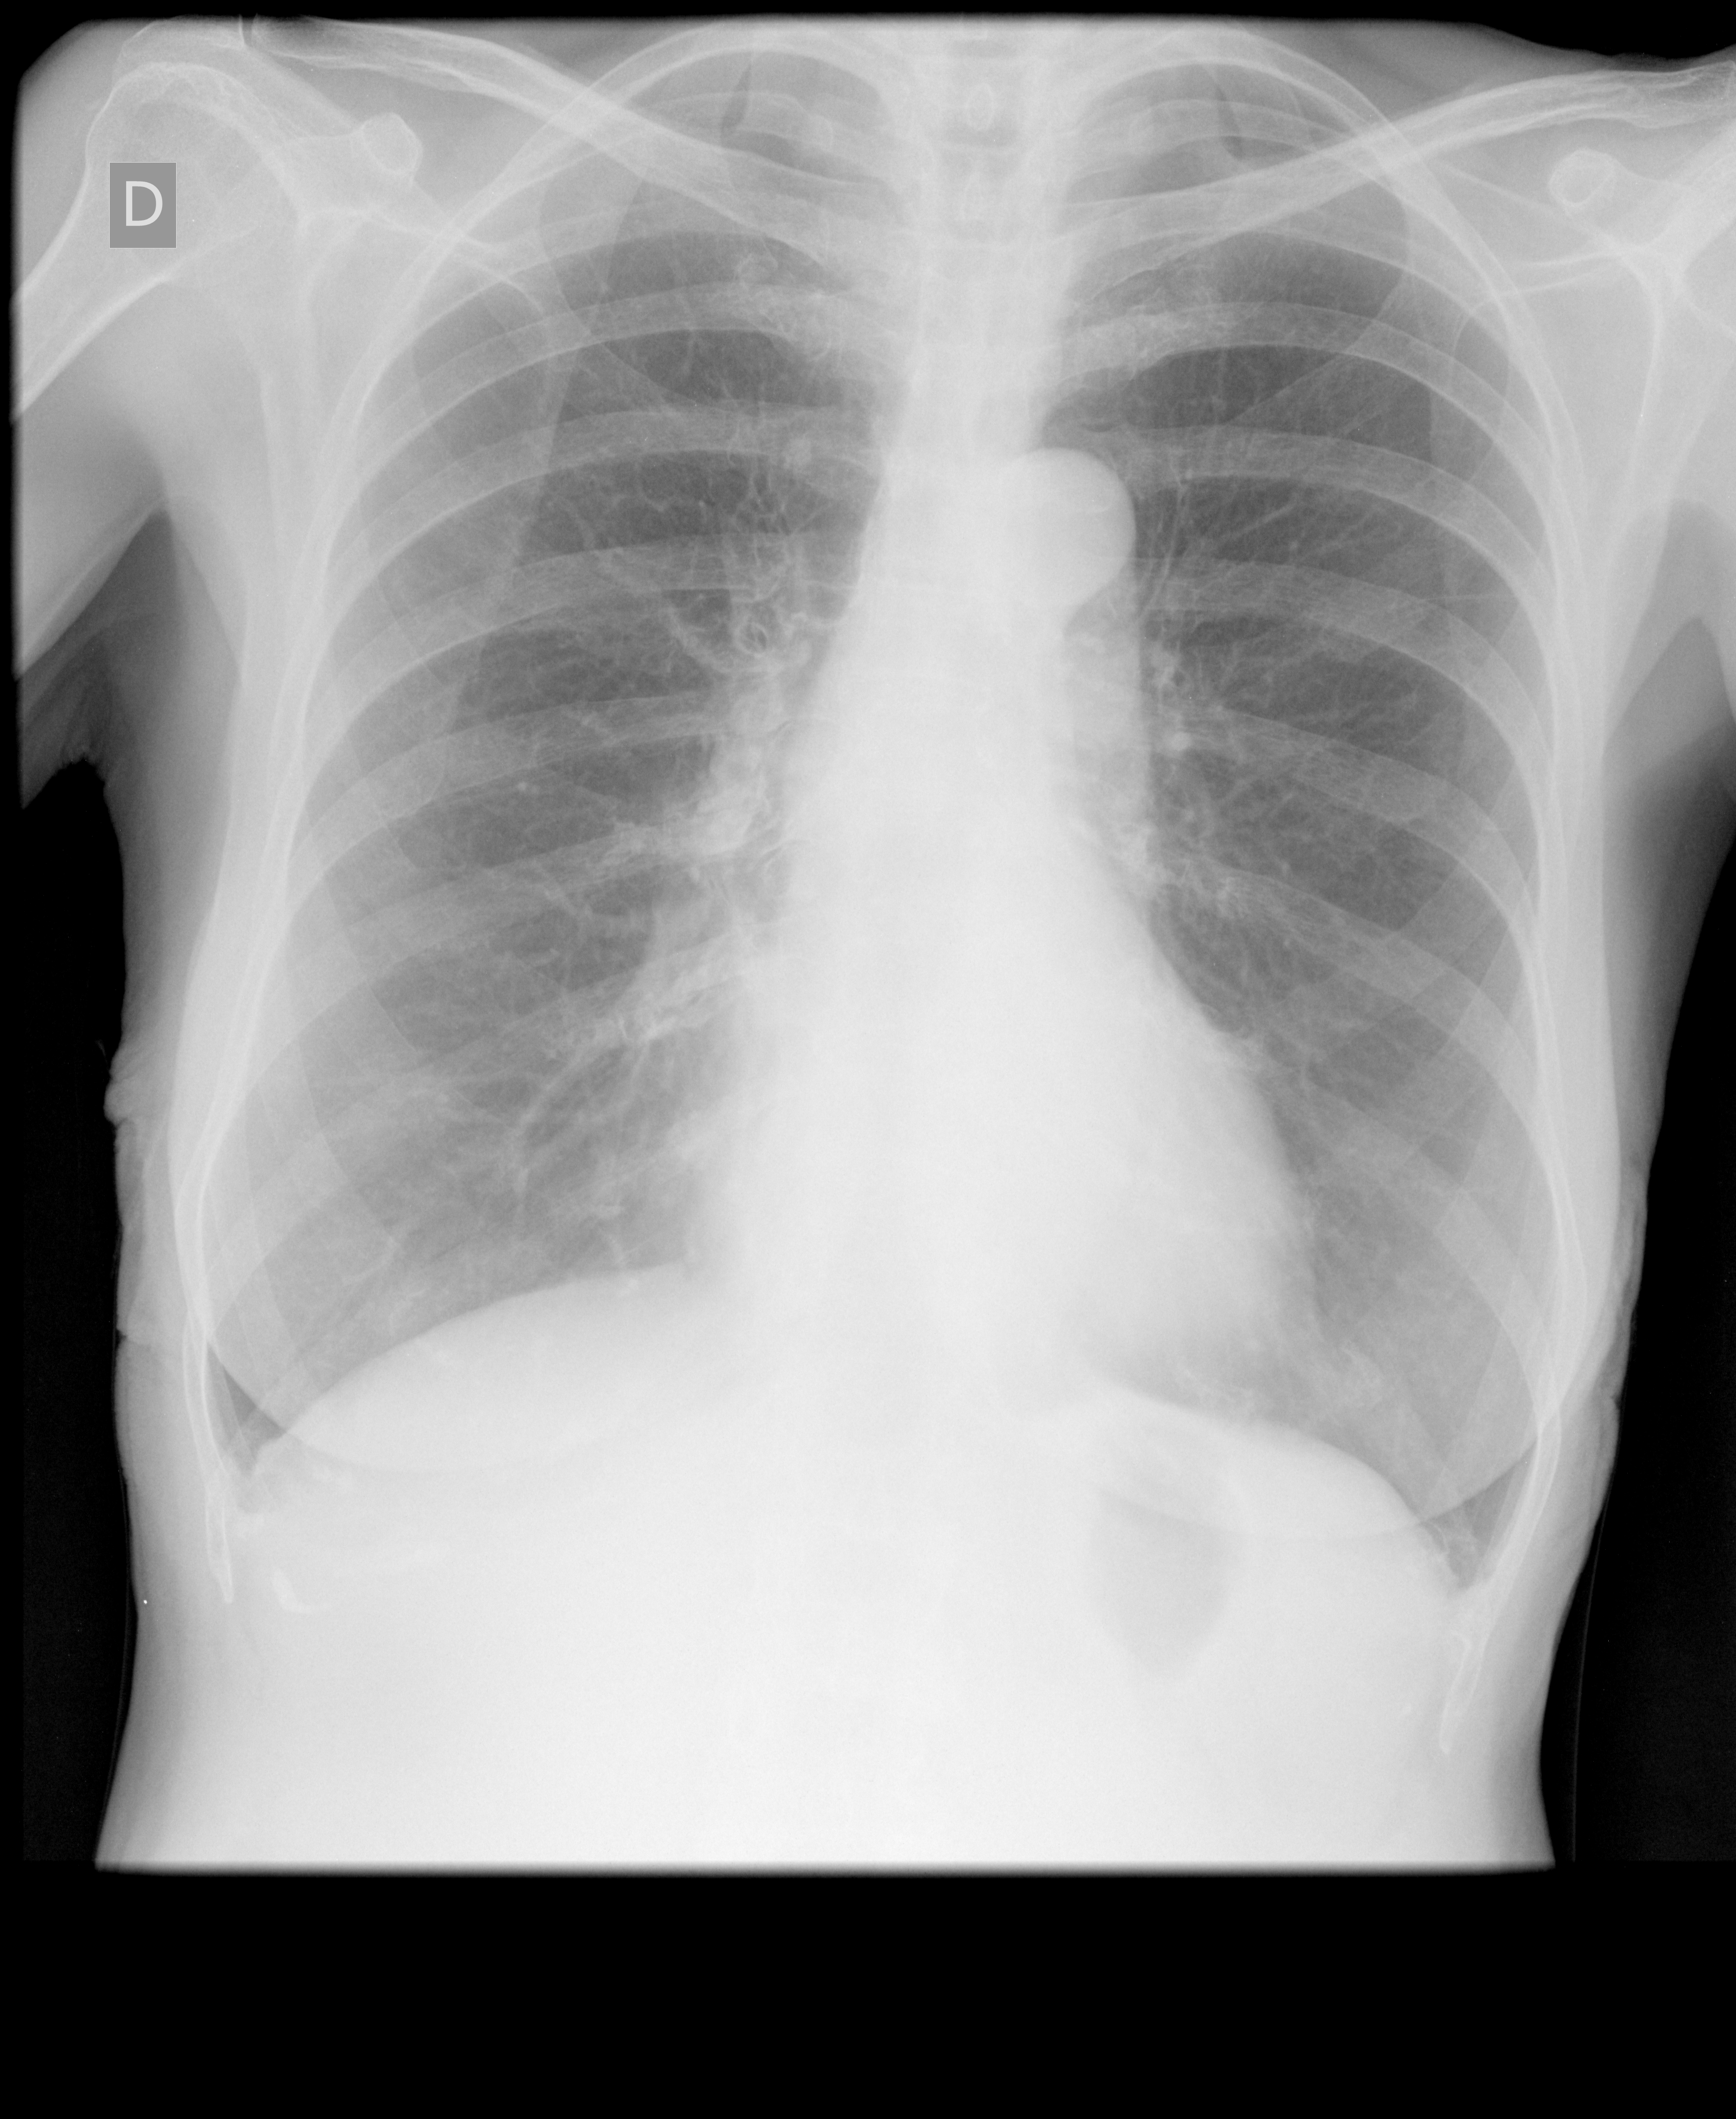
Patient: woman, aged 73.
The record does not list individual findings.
Radiograph of the thorax, PA (posteroanterior) projection.
A nasopharyngeal swab did not detect SARS-CoV-2 in this patient.